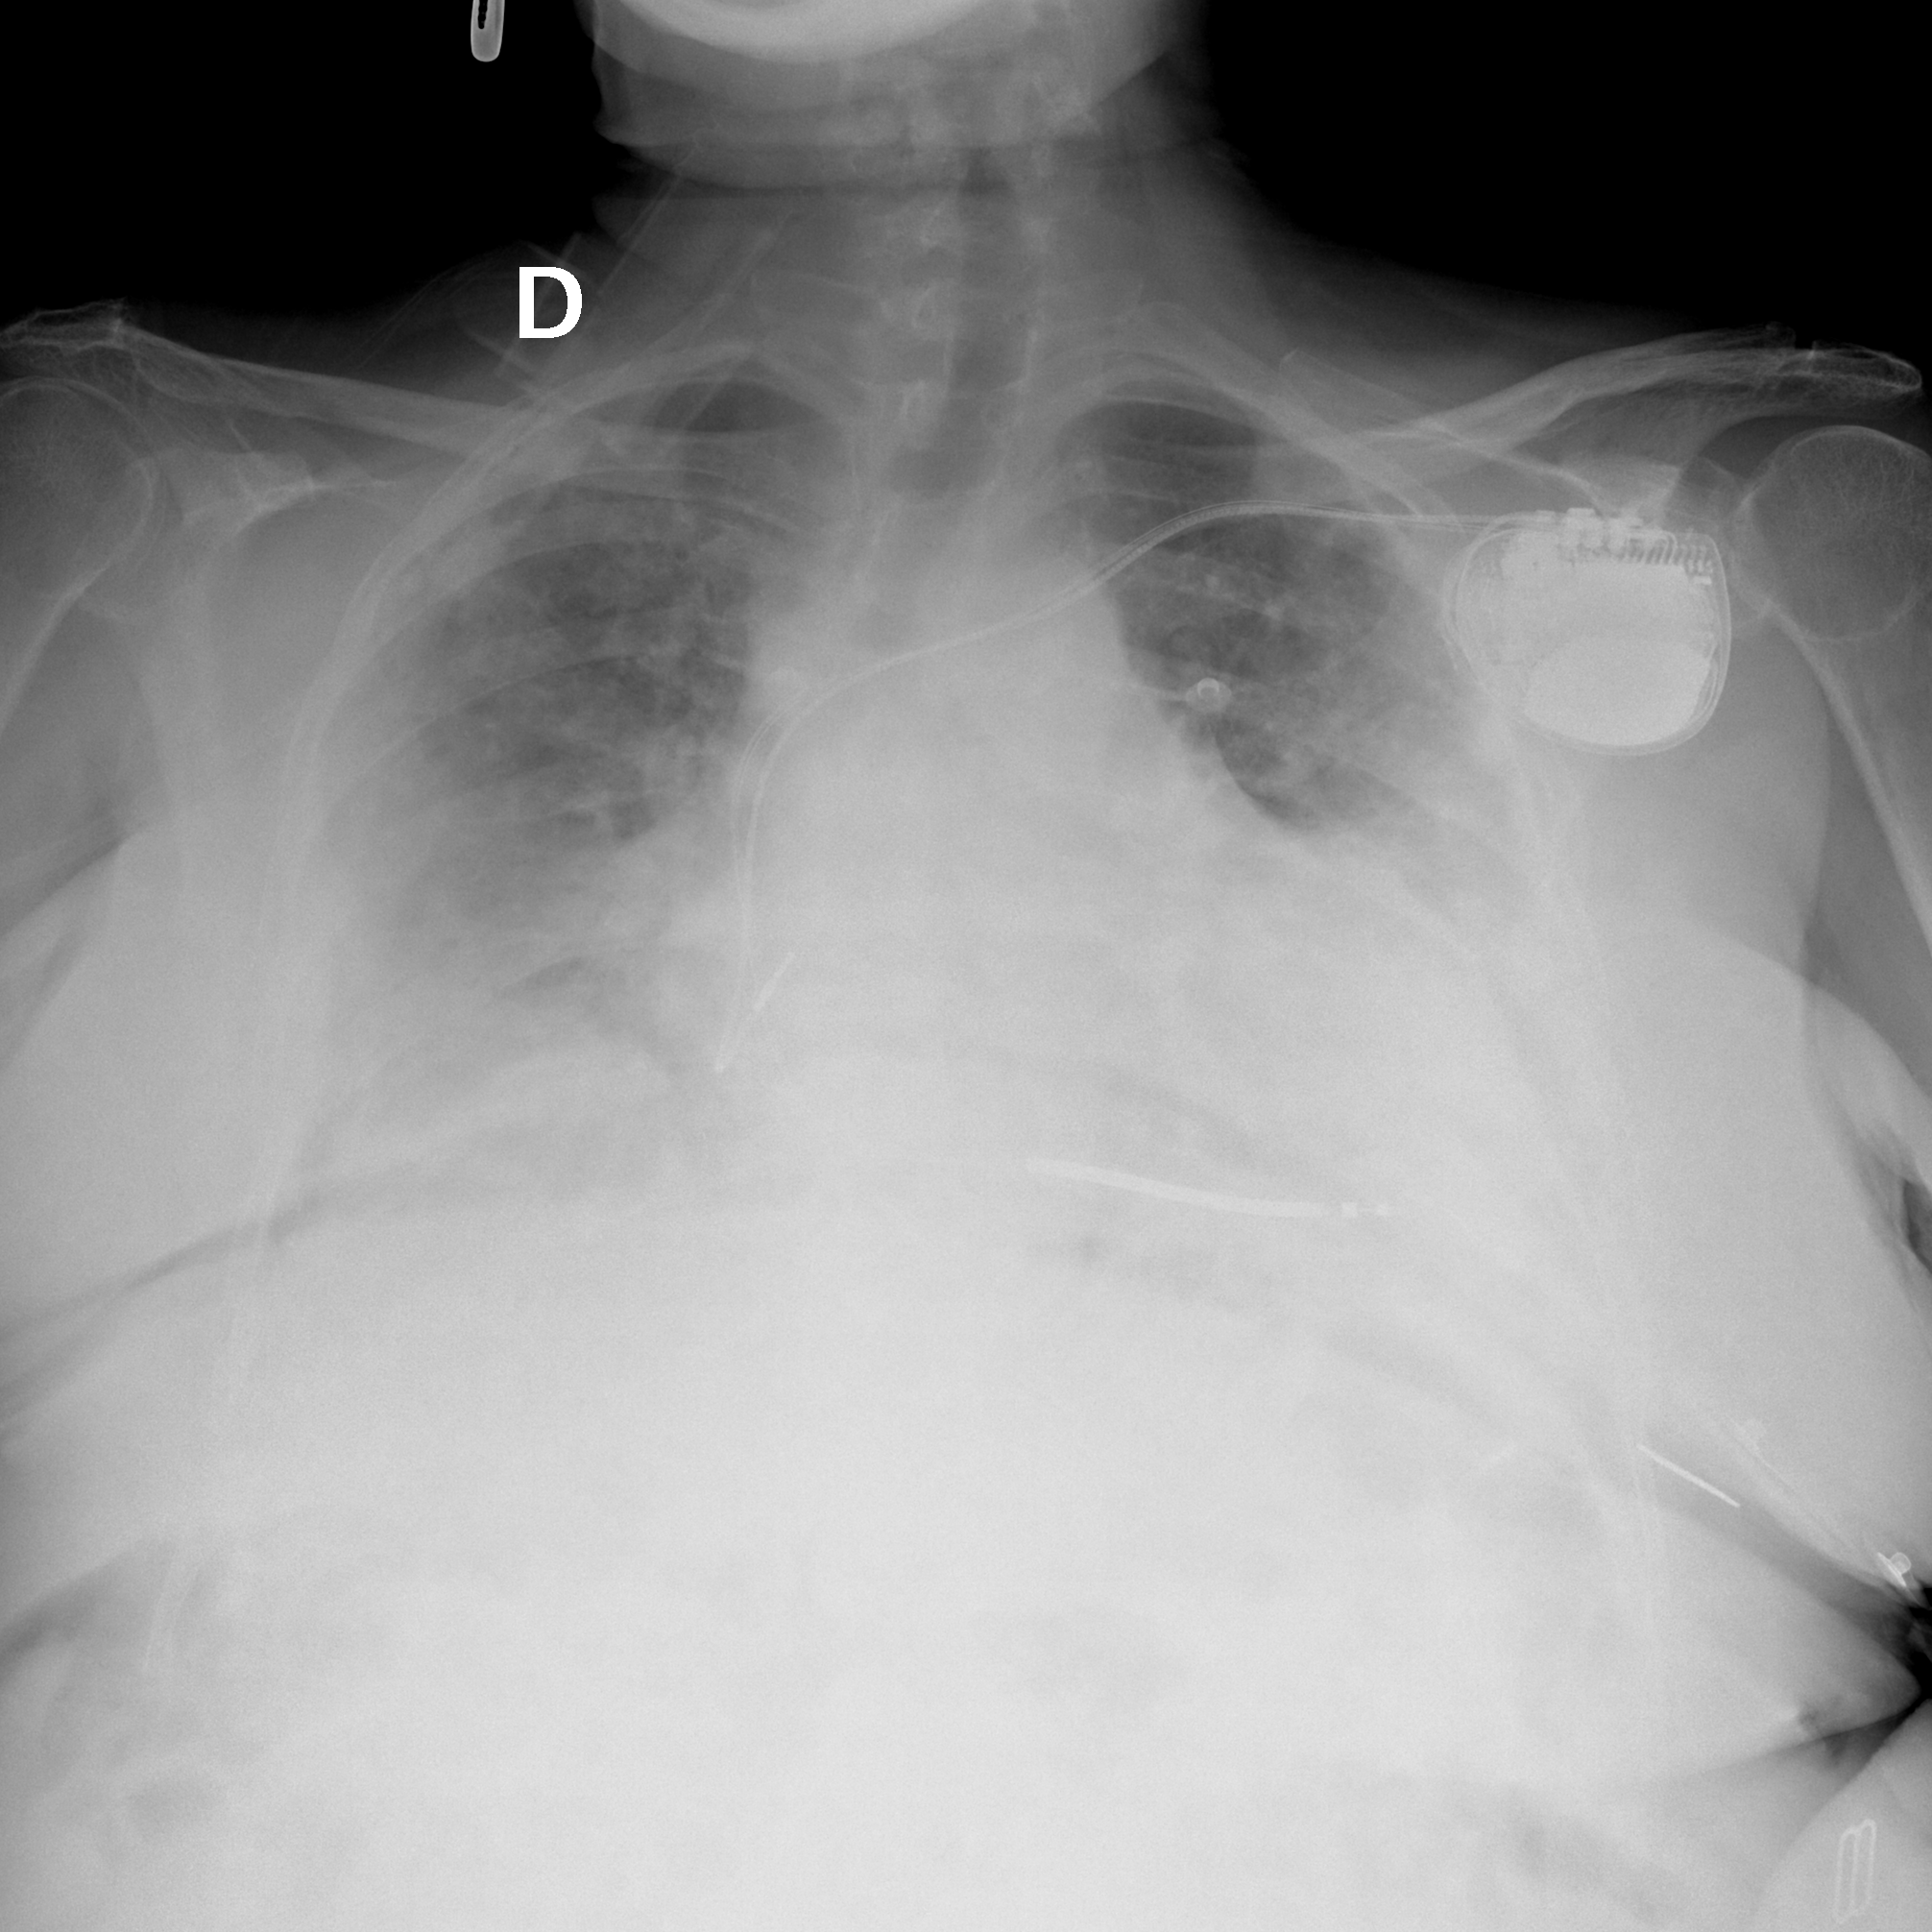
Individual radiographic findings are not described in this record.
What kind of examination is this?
Radiograph of the thorax, anteroposterior (AP) projection.
A nasopharyngeal swab confirmed SARS-CoV-2 infection in this patient.